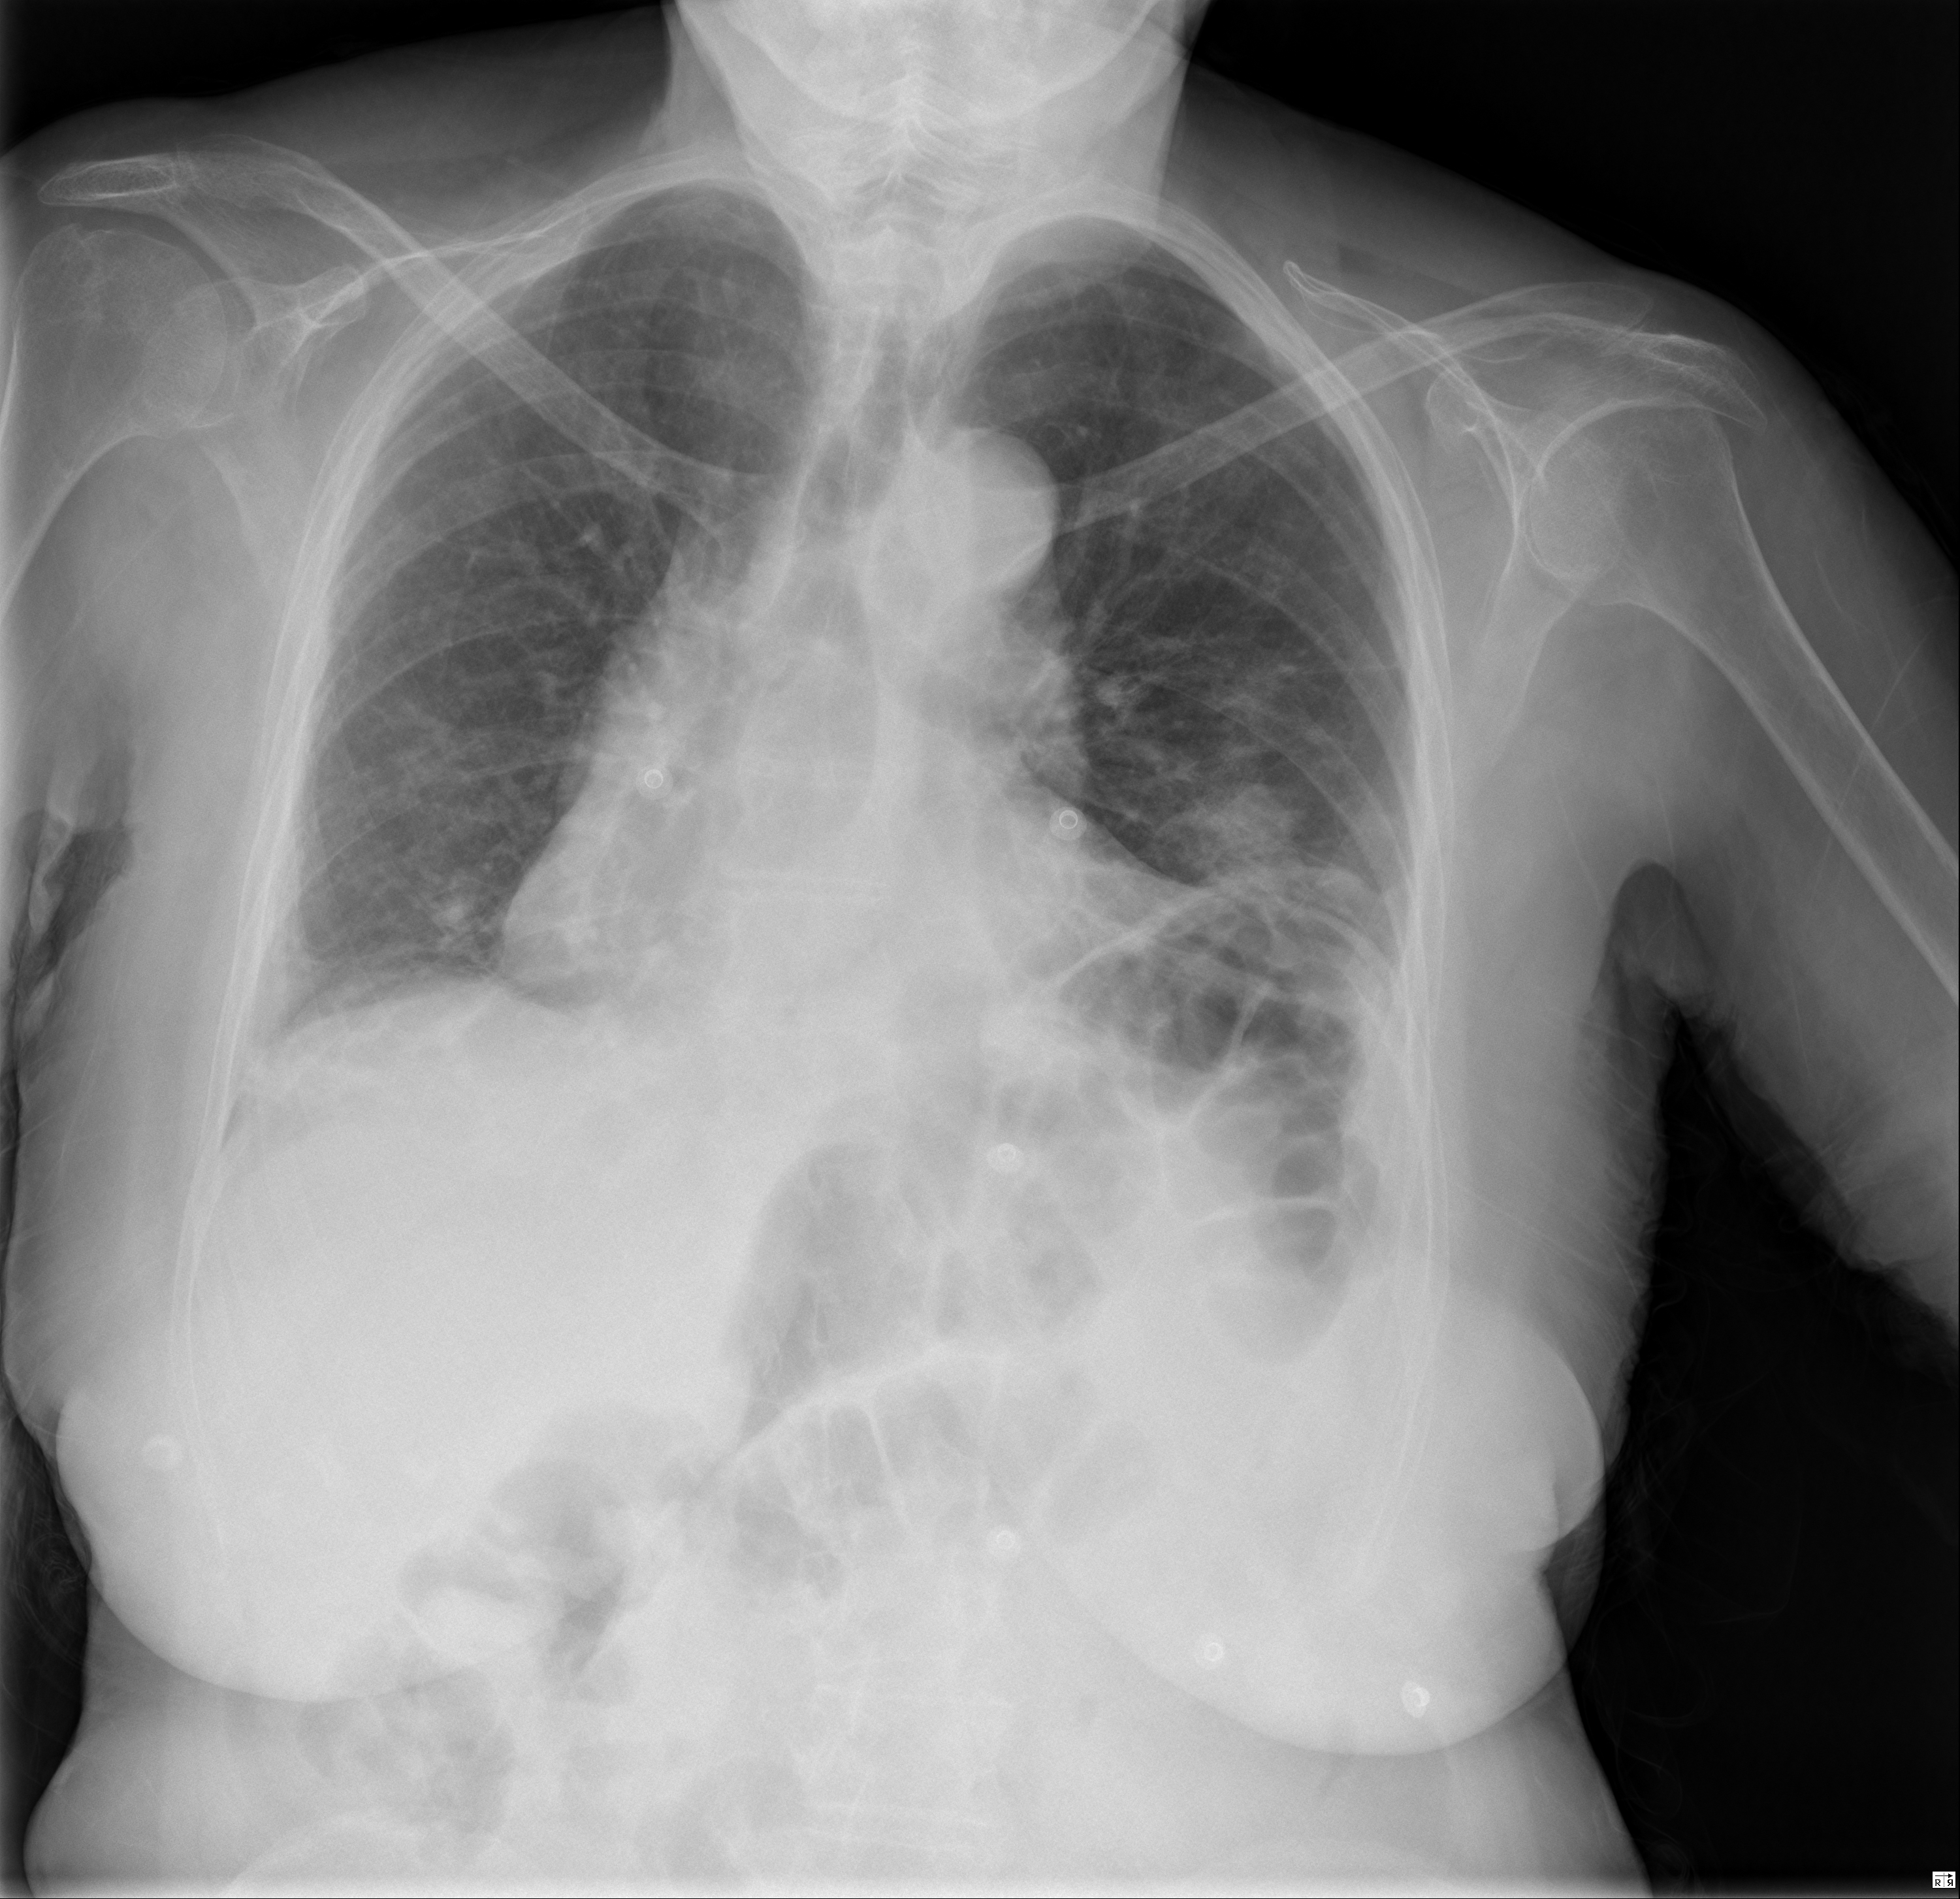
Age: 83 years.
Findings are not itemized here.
Examination: chest X-ray
Sex: female
COVID-19 swab: positive